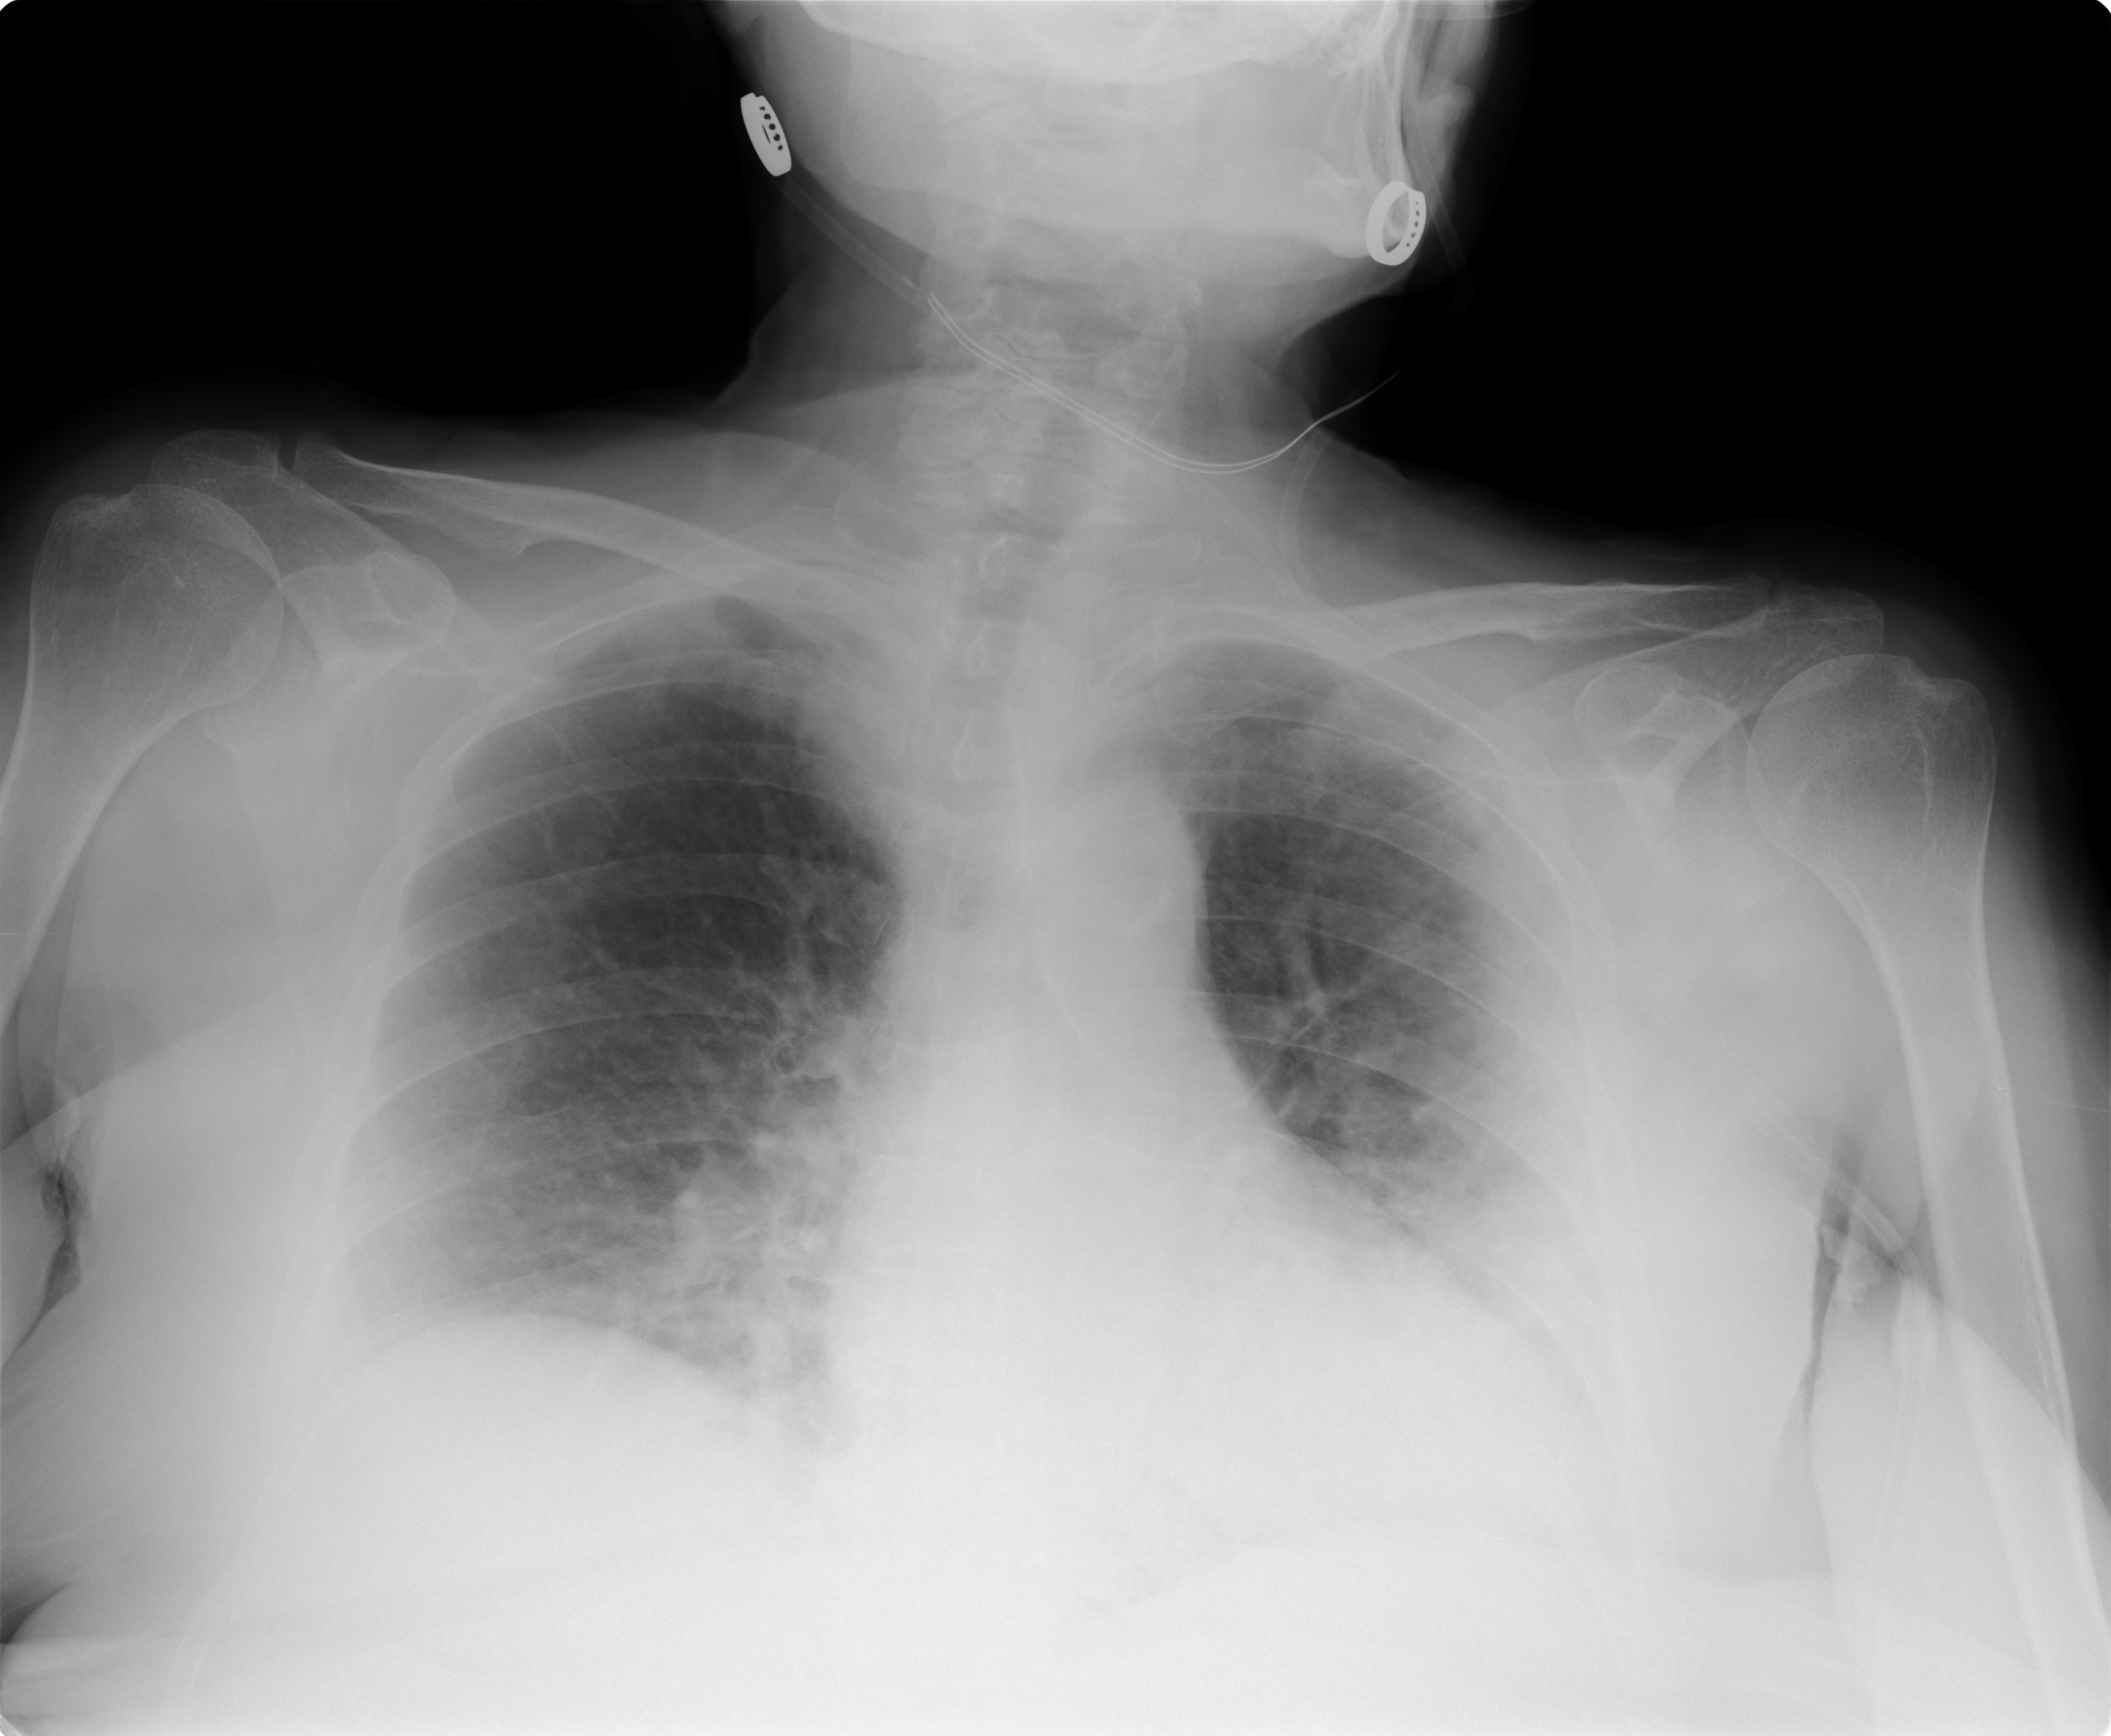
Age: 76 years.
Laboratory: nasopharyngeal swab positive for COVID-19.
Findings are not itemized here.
{"study": "chest X-ray", "patient_sex": "female", "radiologist_label": "abnormal finding present"}